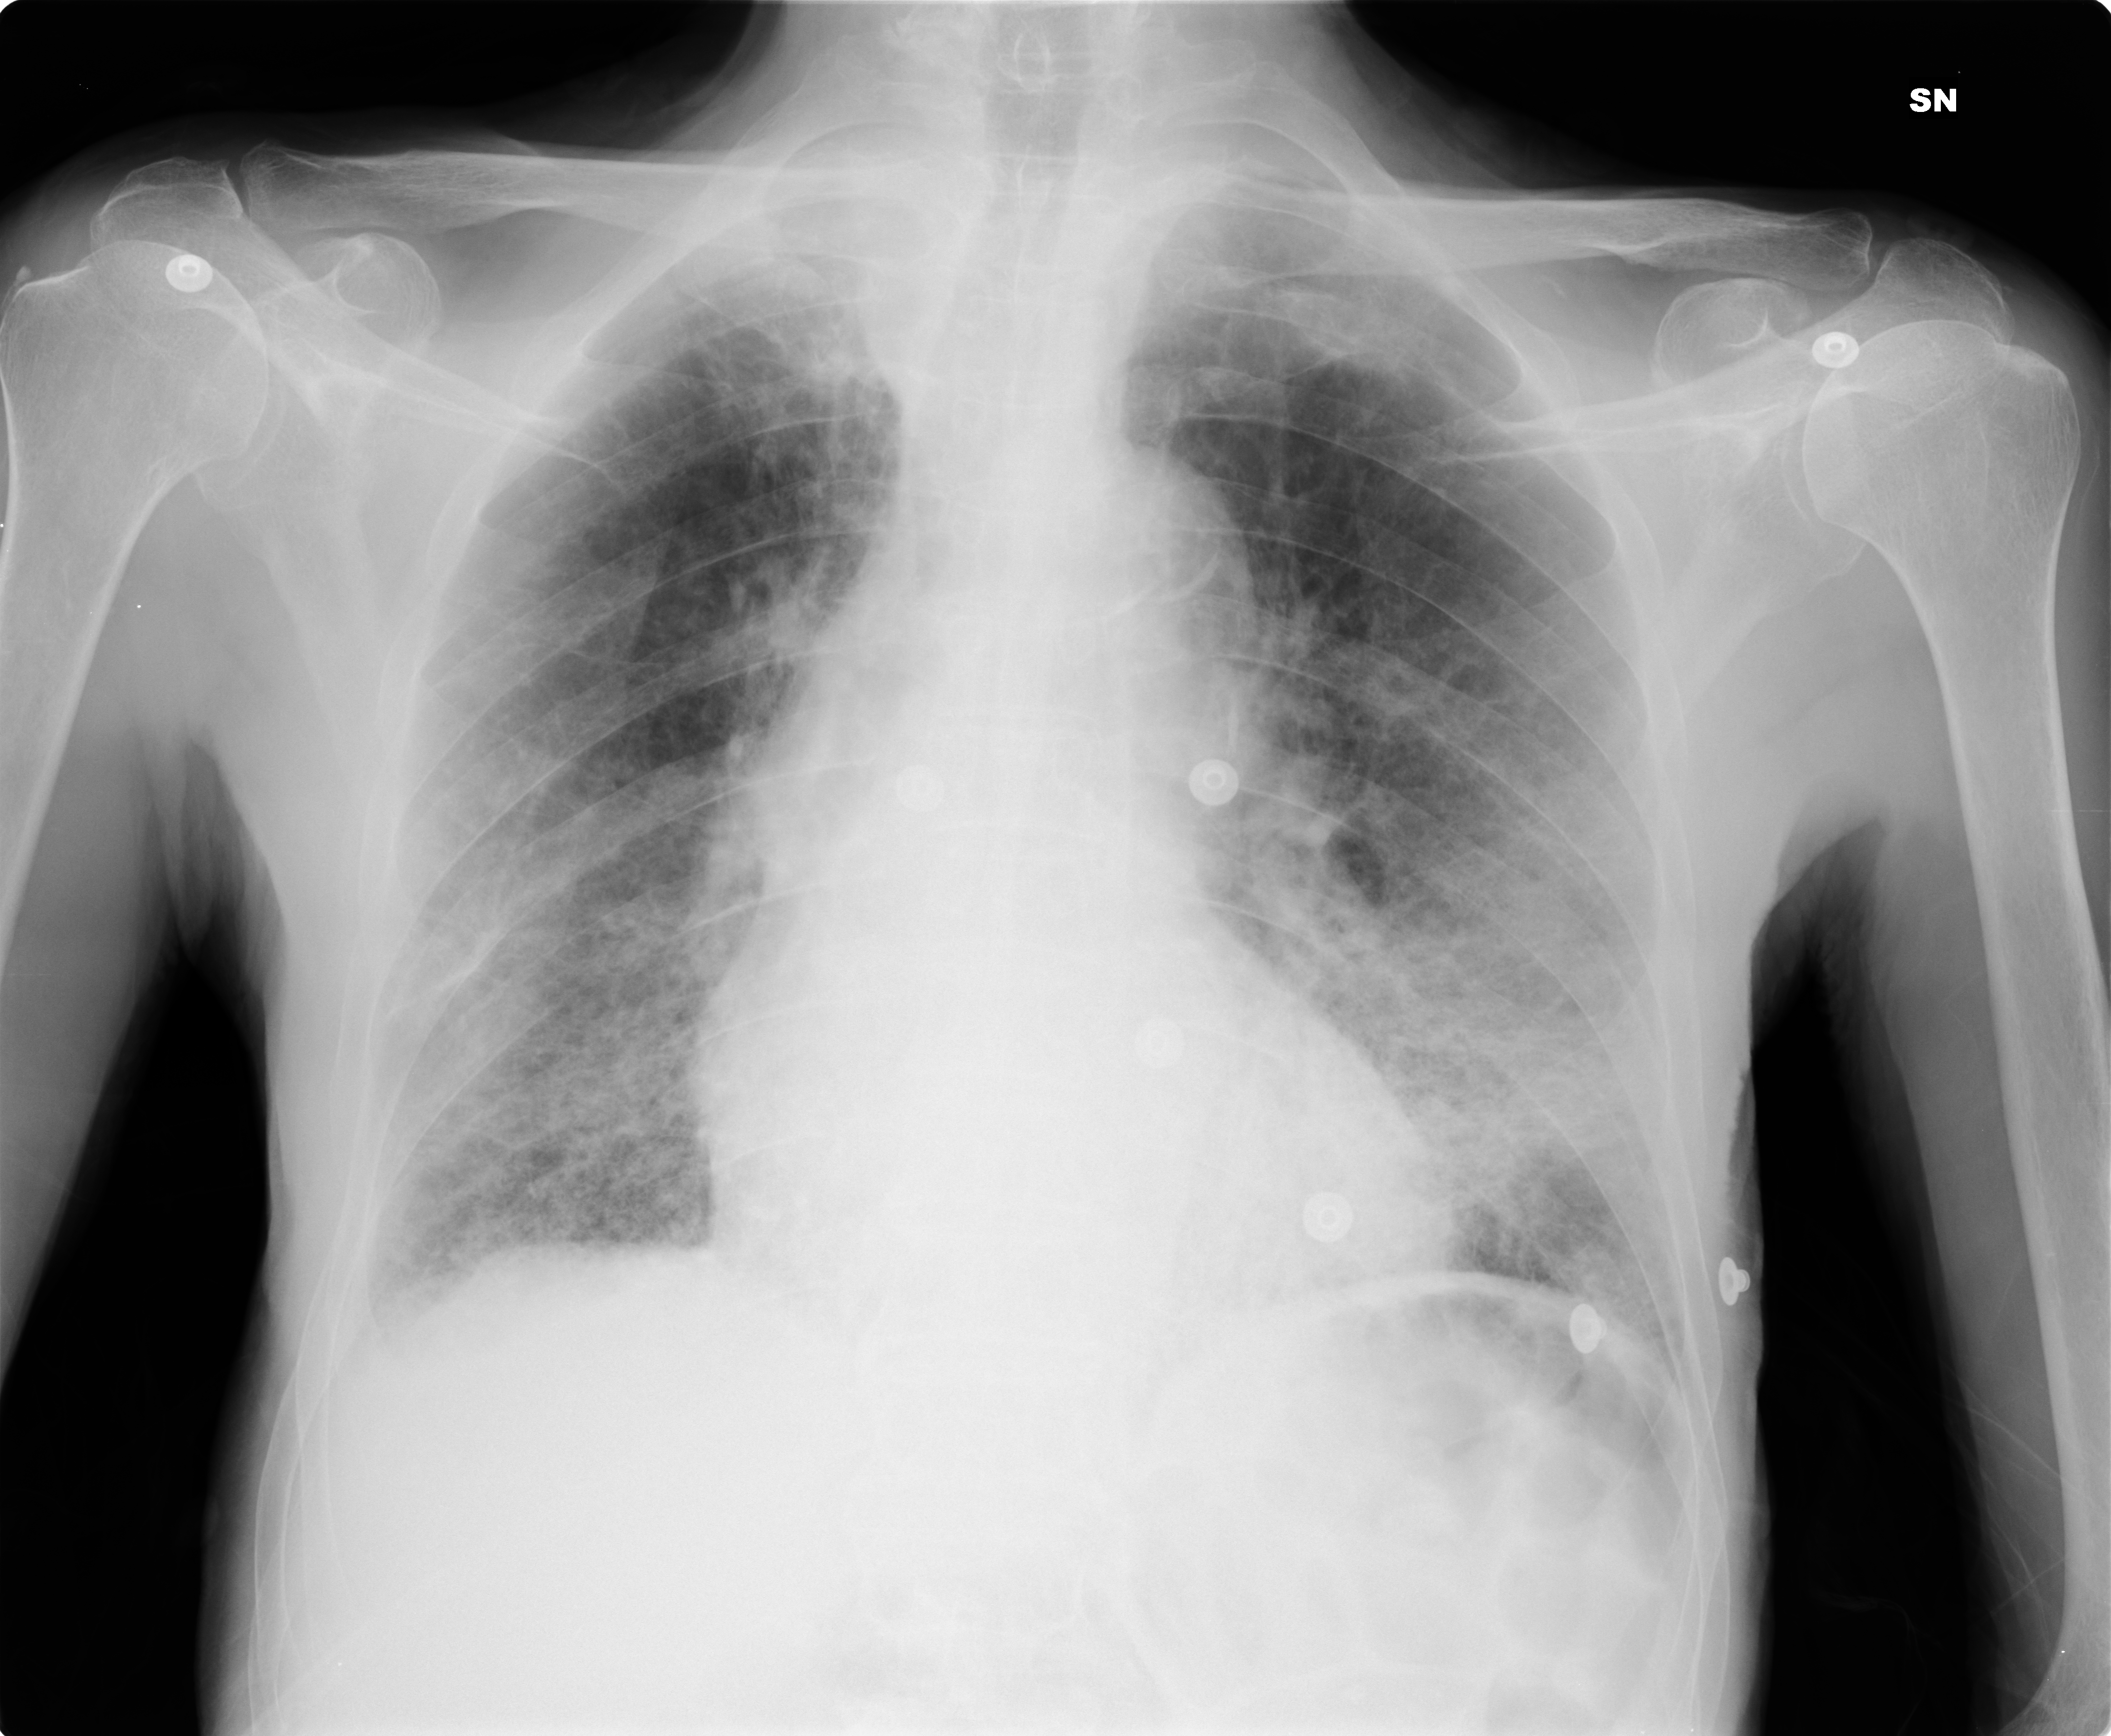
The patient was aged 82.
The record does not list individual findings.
{"study": "chest X-ray", "patient_sex": "male", "radiologist_label": "abnormal finding present", "sars_cov_2_swab": "positive (virus detected)"}